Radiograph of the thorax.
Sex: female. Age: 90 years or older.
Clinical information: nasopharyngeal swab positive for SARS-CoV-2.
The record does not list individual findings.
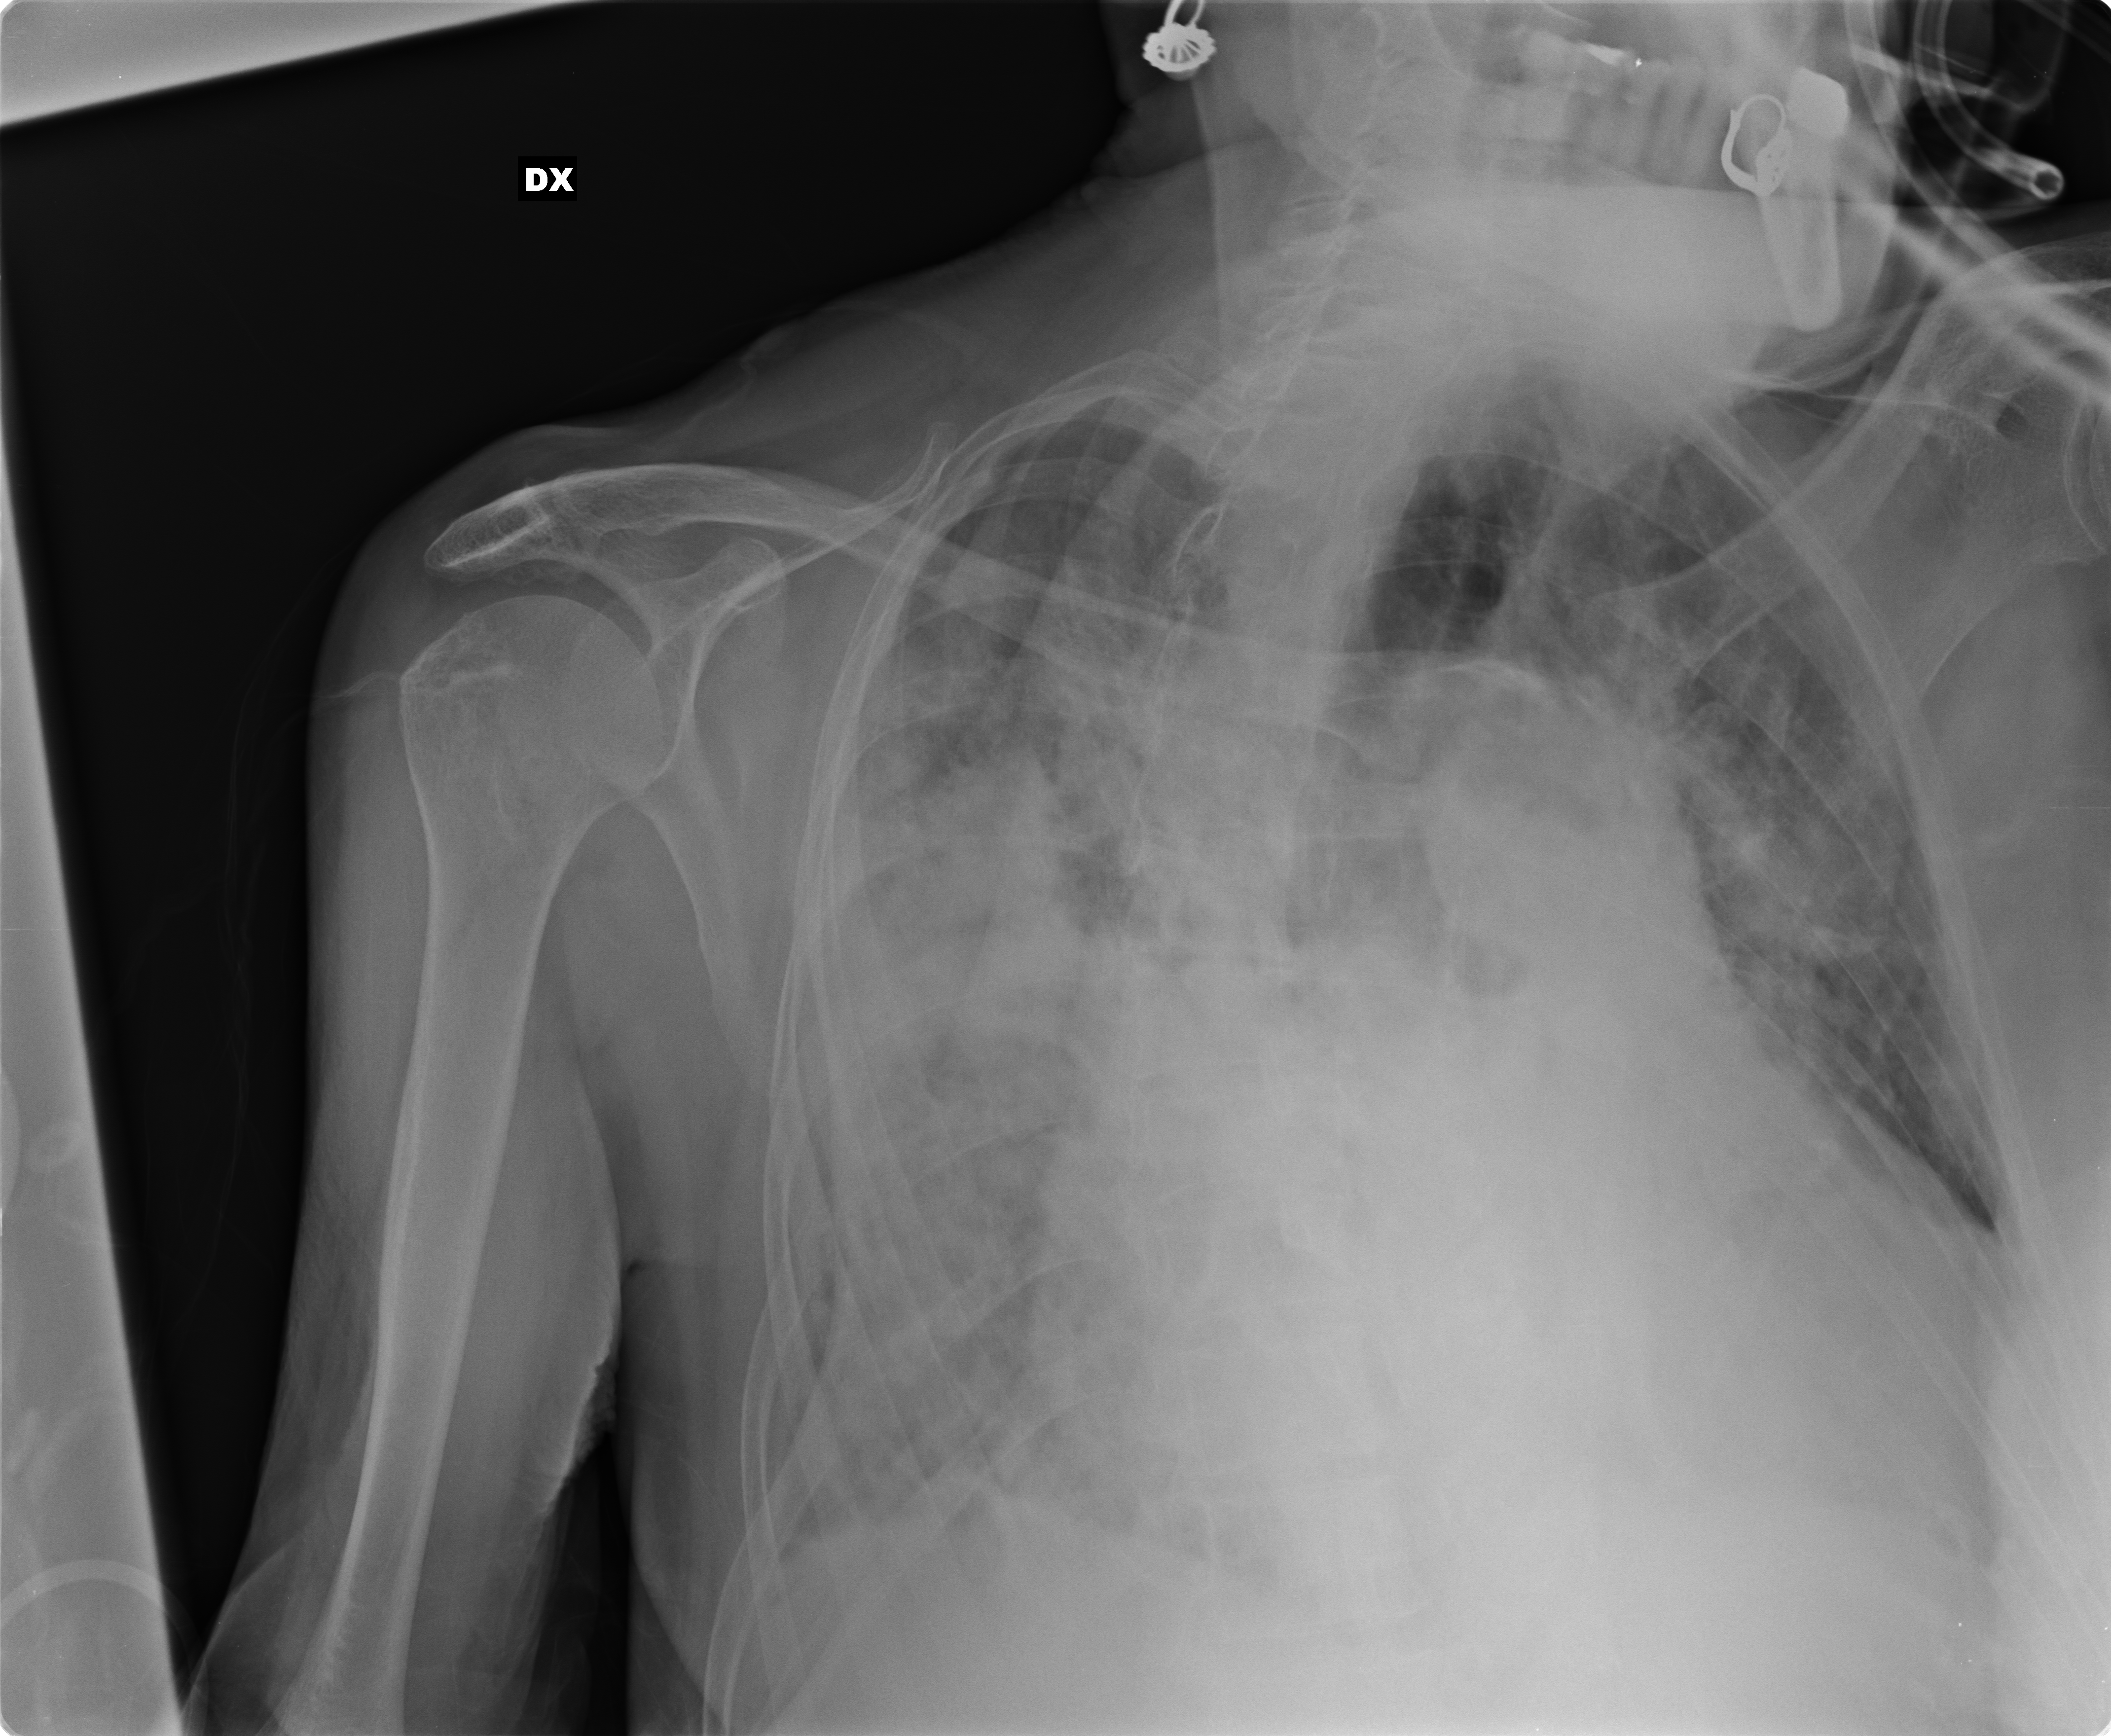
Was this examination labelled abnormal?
Yes. Radiologists recorded an abnormal finding.